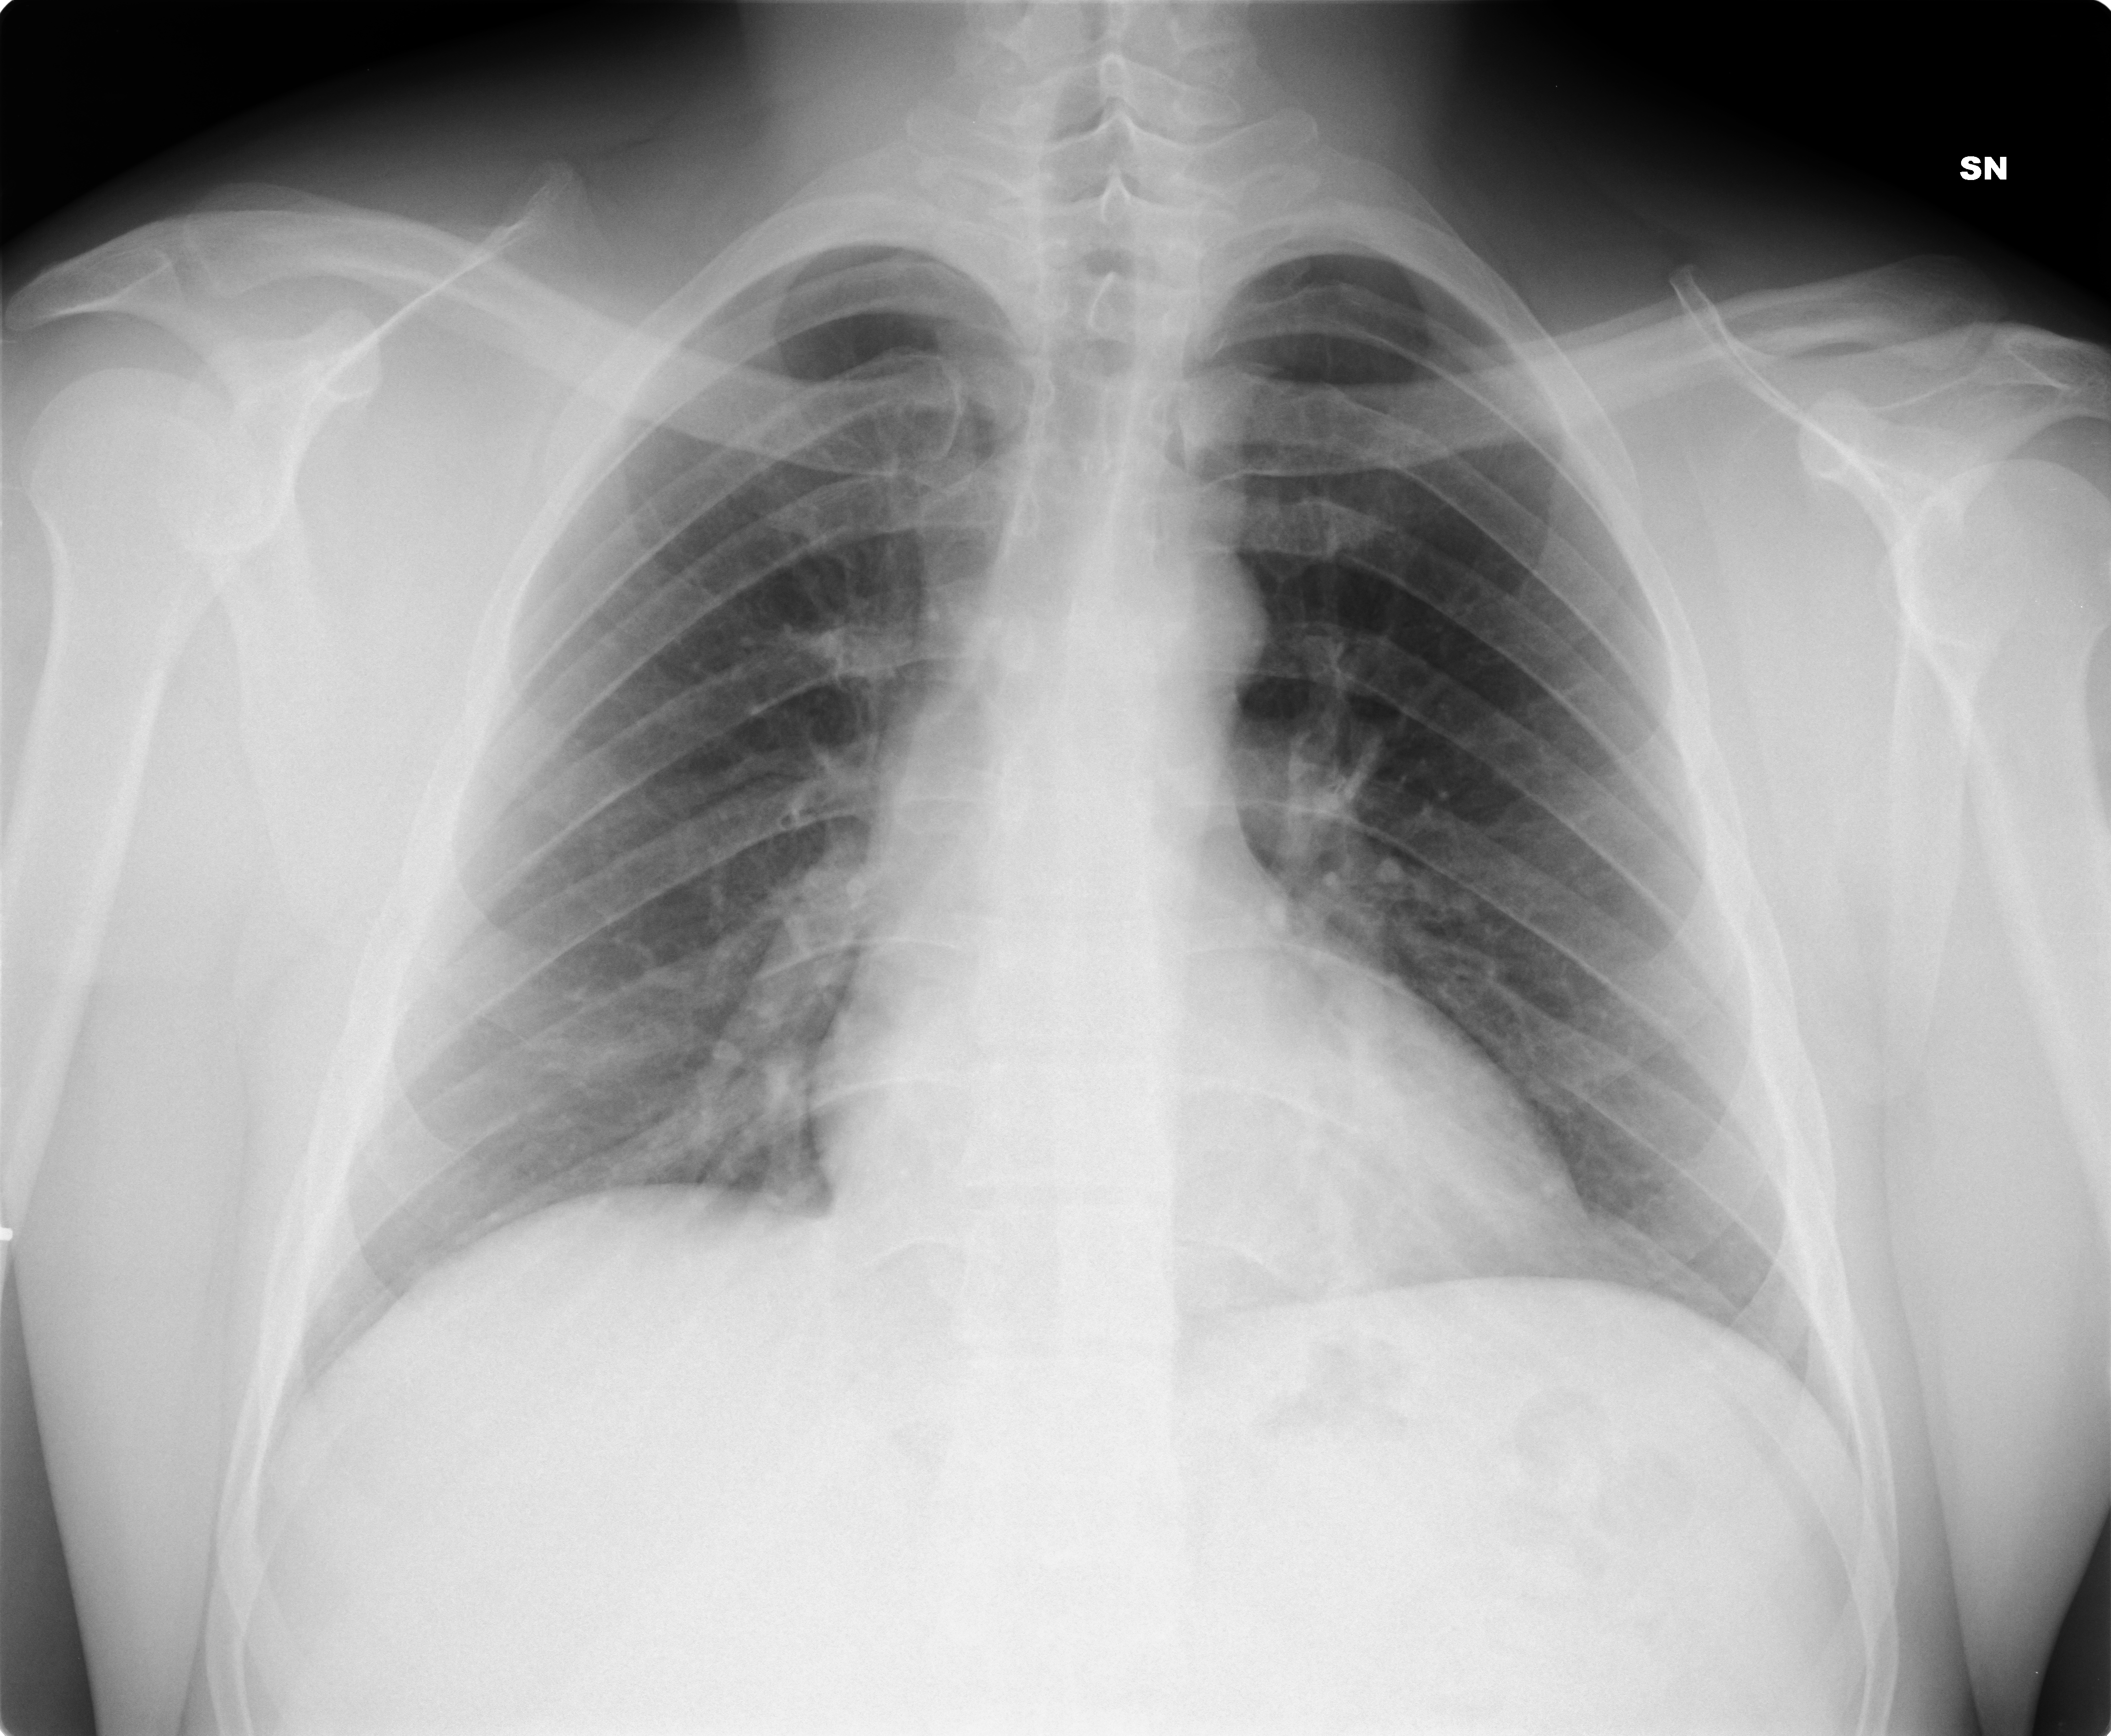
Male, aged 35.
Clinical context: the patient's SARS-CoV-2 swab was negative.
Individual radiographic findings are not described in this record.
Examination: chest radiograph.
On radiologist review, no apparent lung pathology was seen.